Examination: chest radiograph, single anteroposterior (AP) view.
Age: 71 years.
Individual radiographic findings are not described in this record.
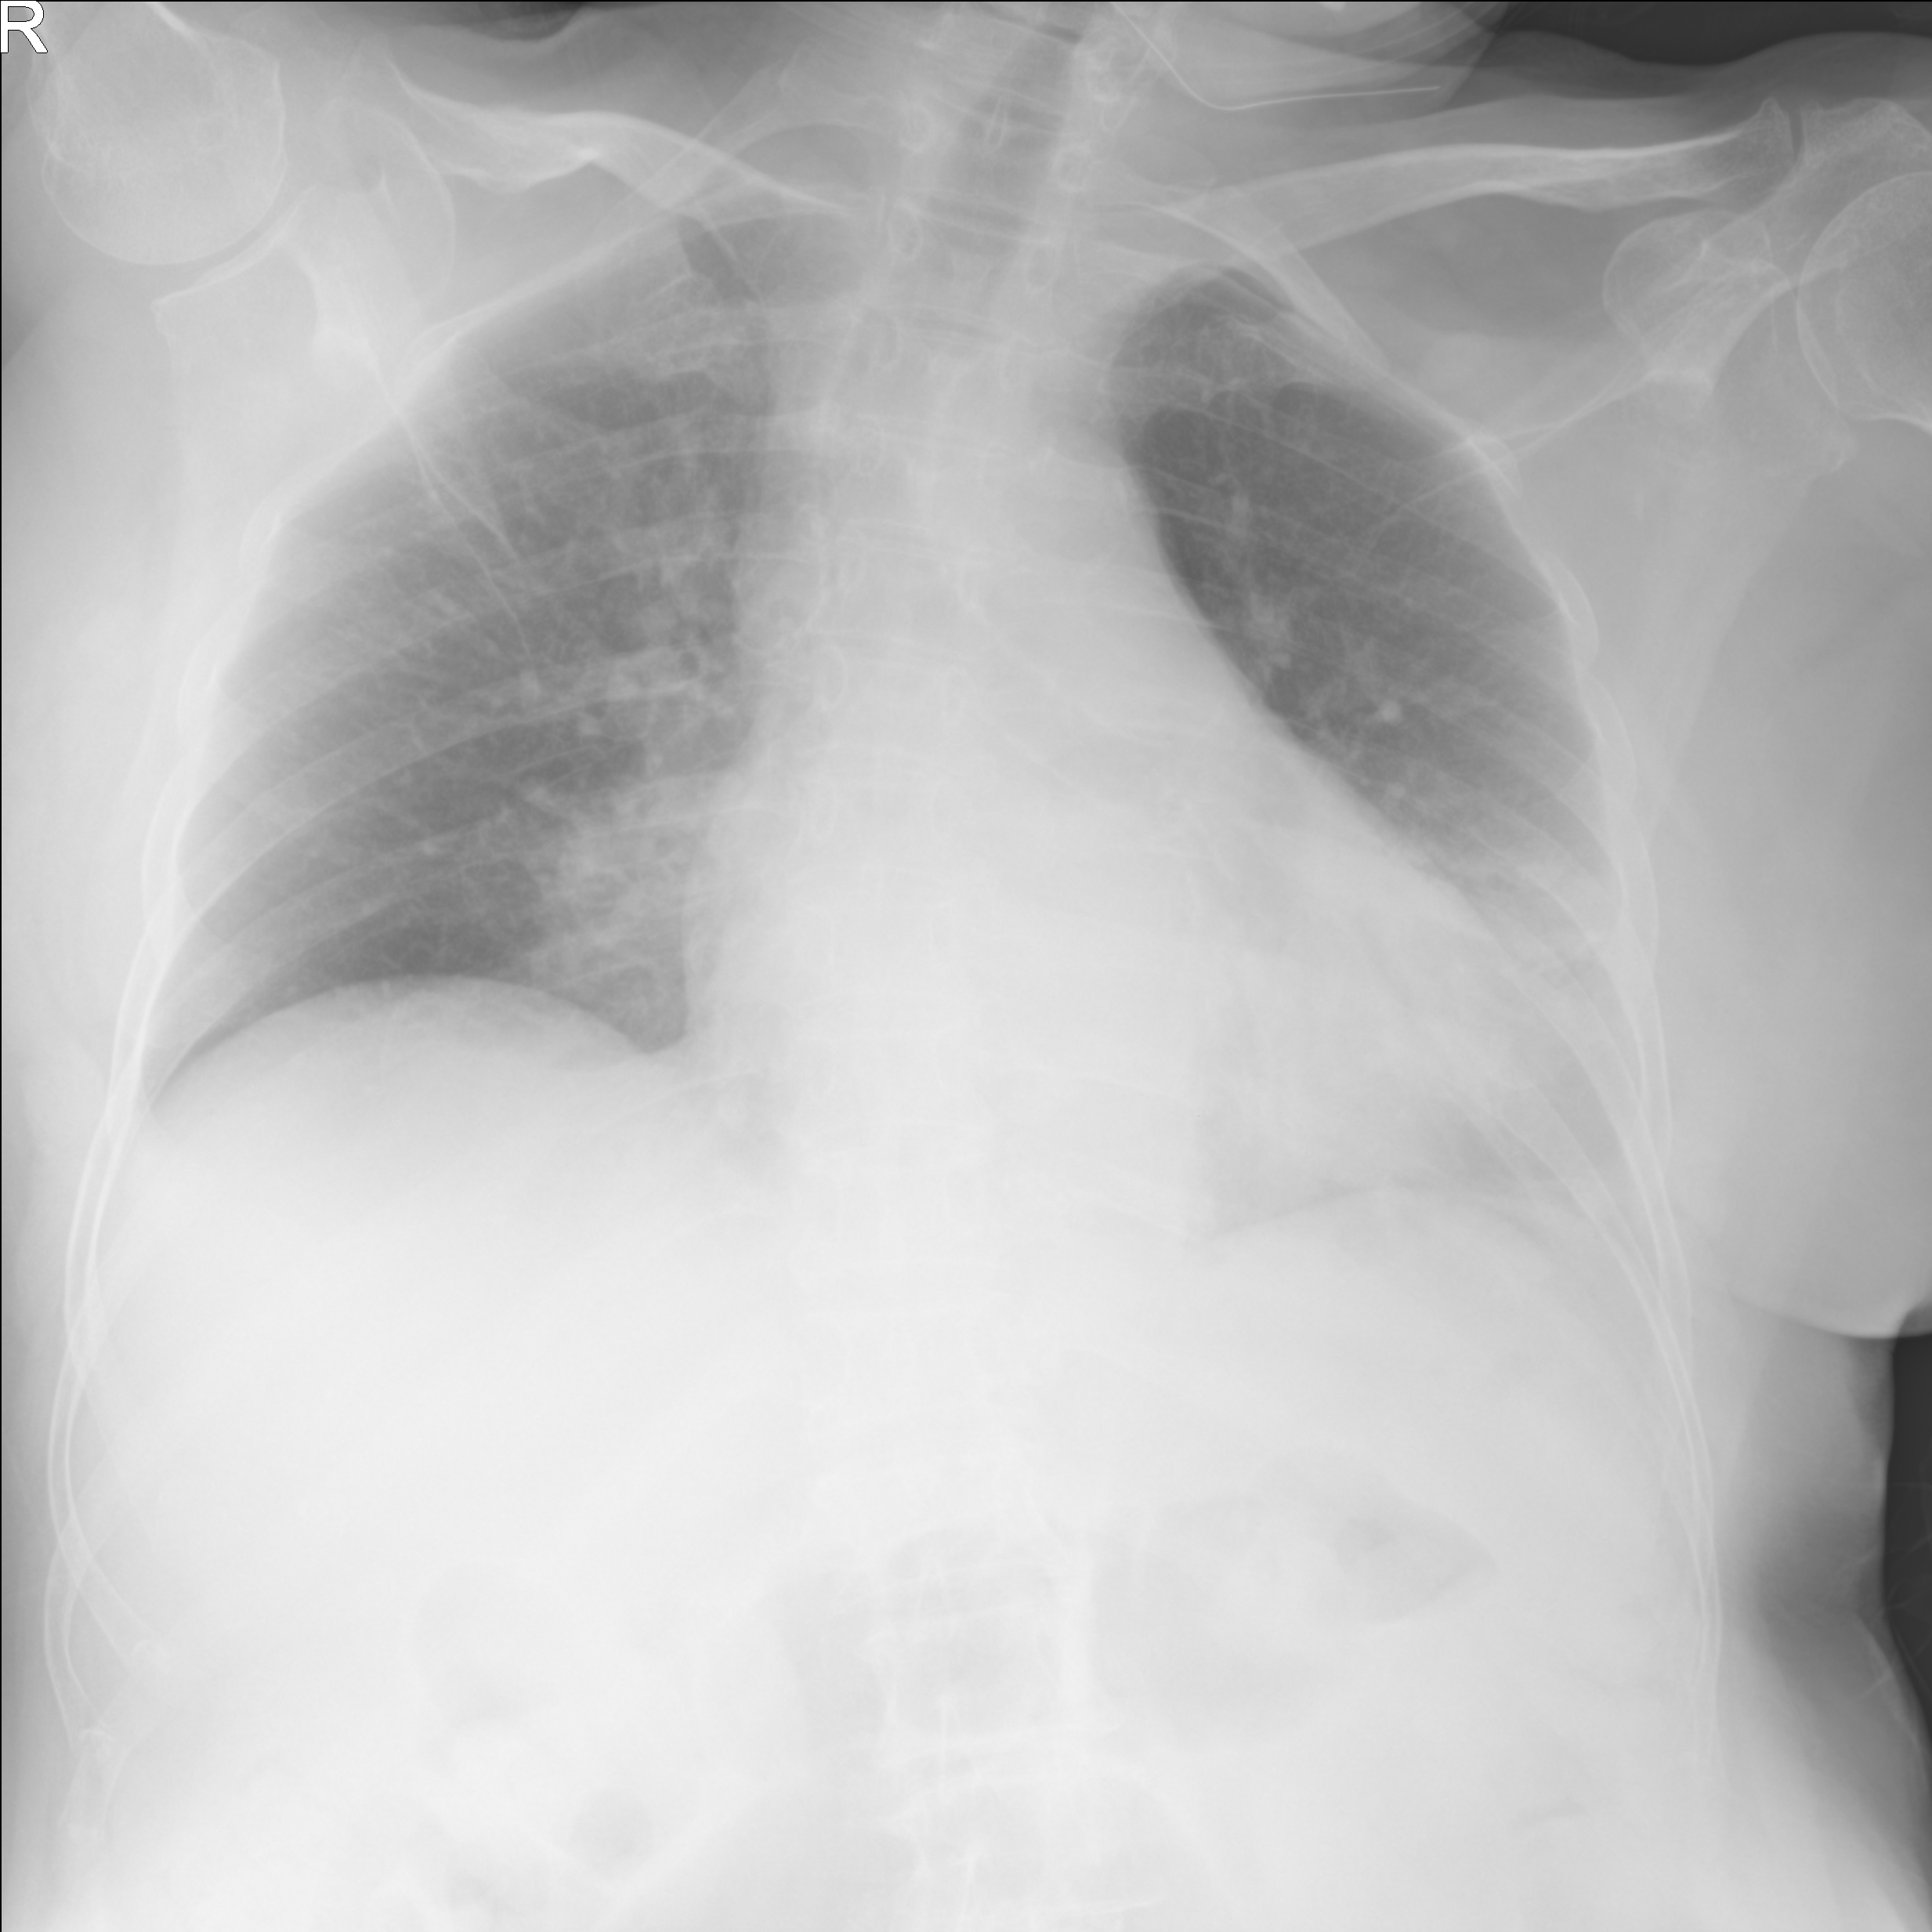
Sex: female
COVID-19 swab: positive (virus detected)